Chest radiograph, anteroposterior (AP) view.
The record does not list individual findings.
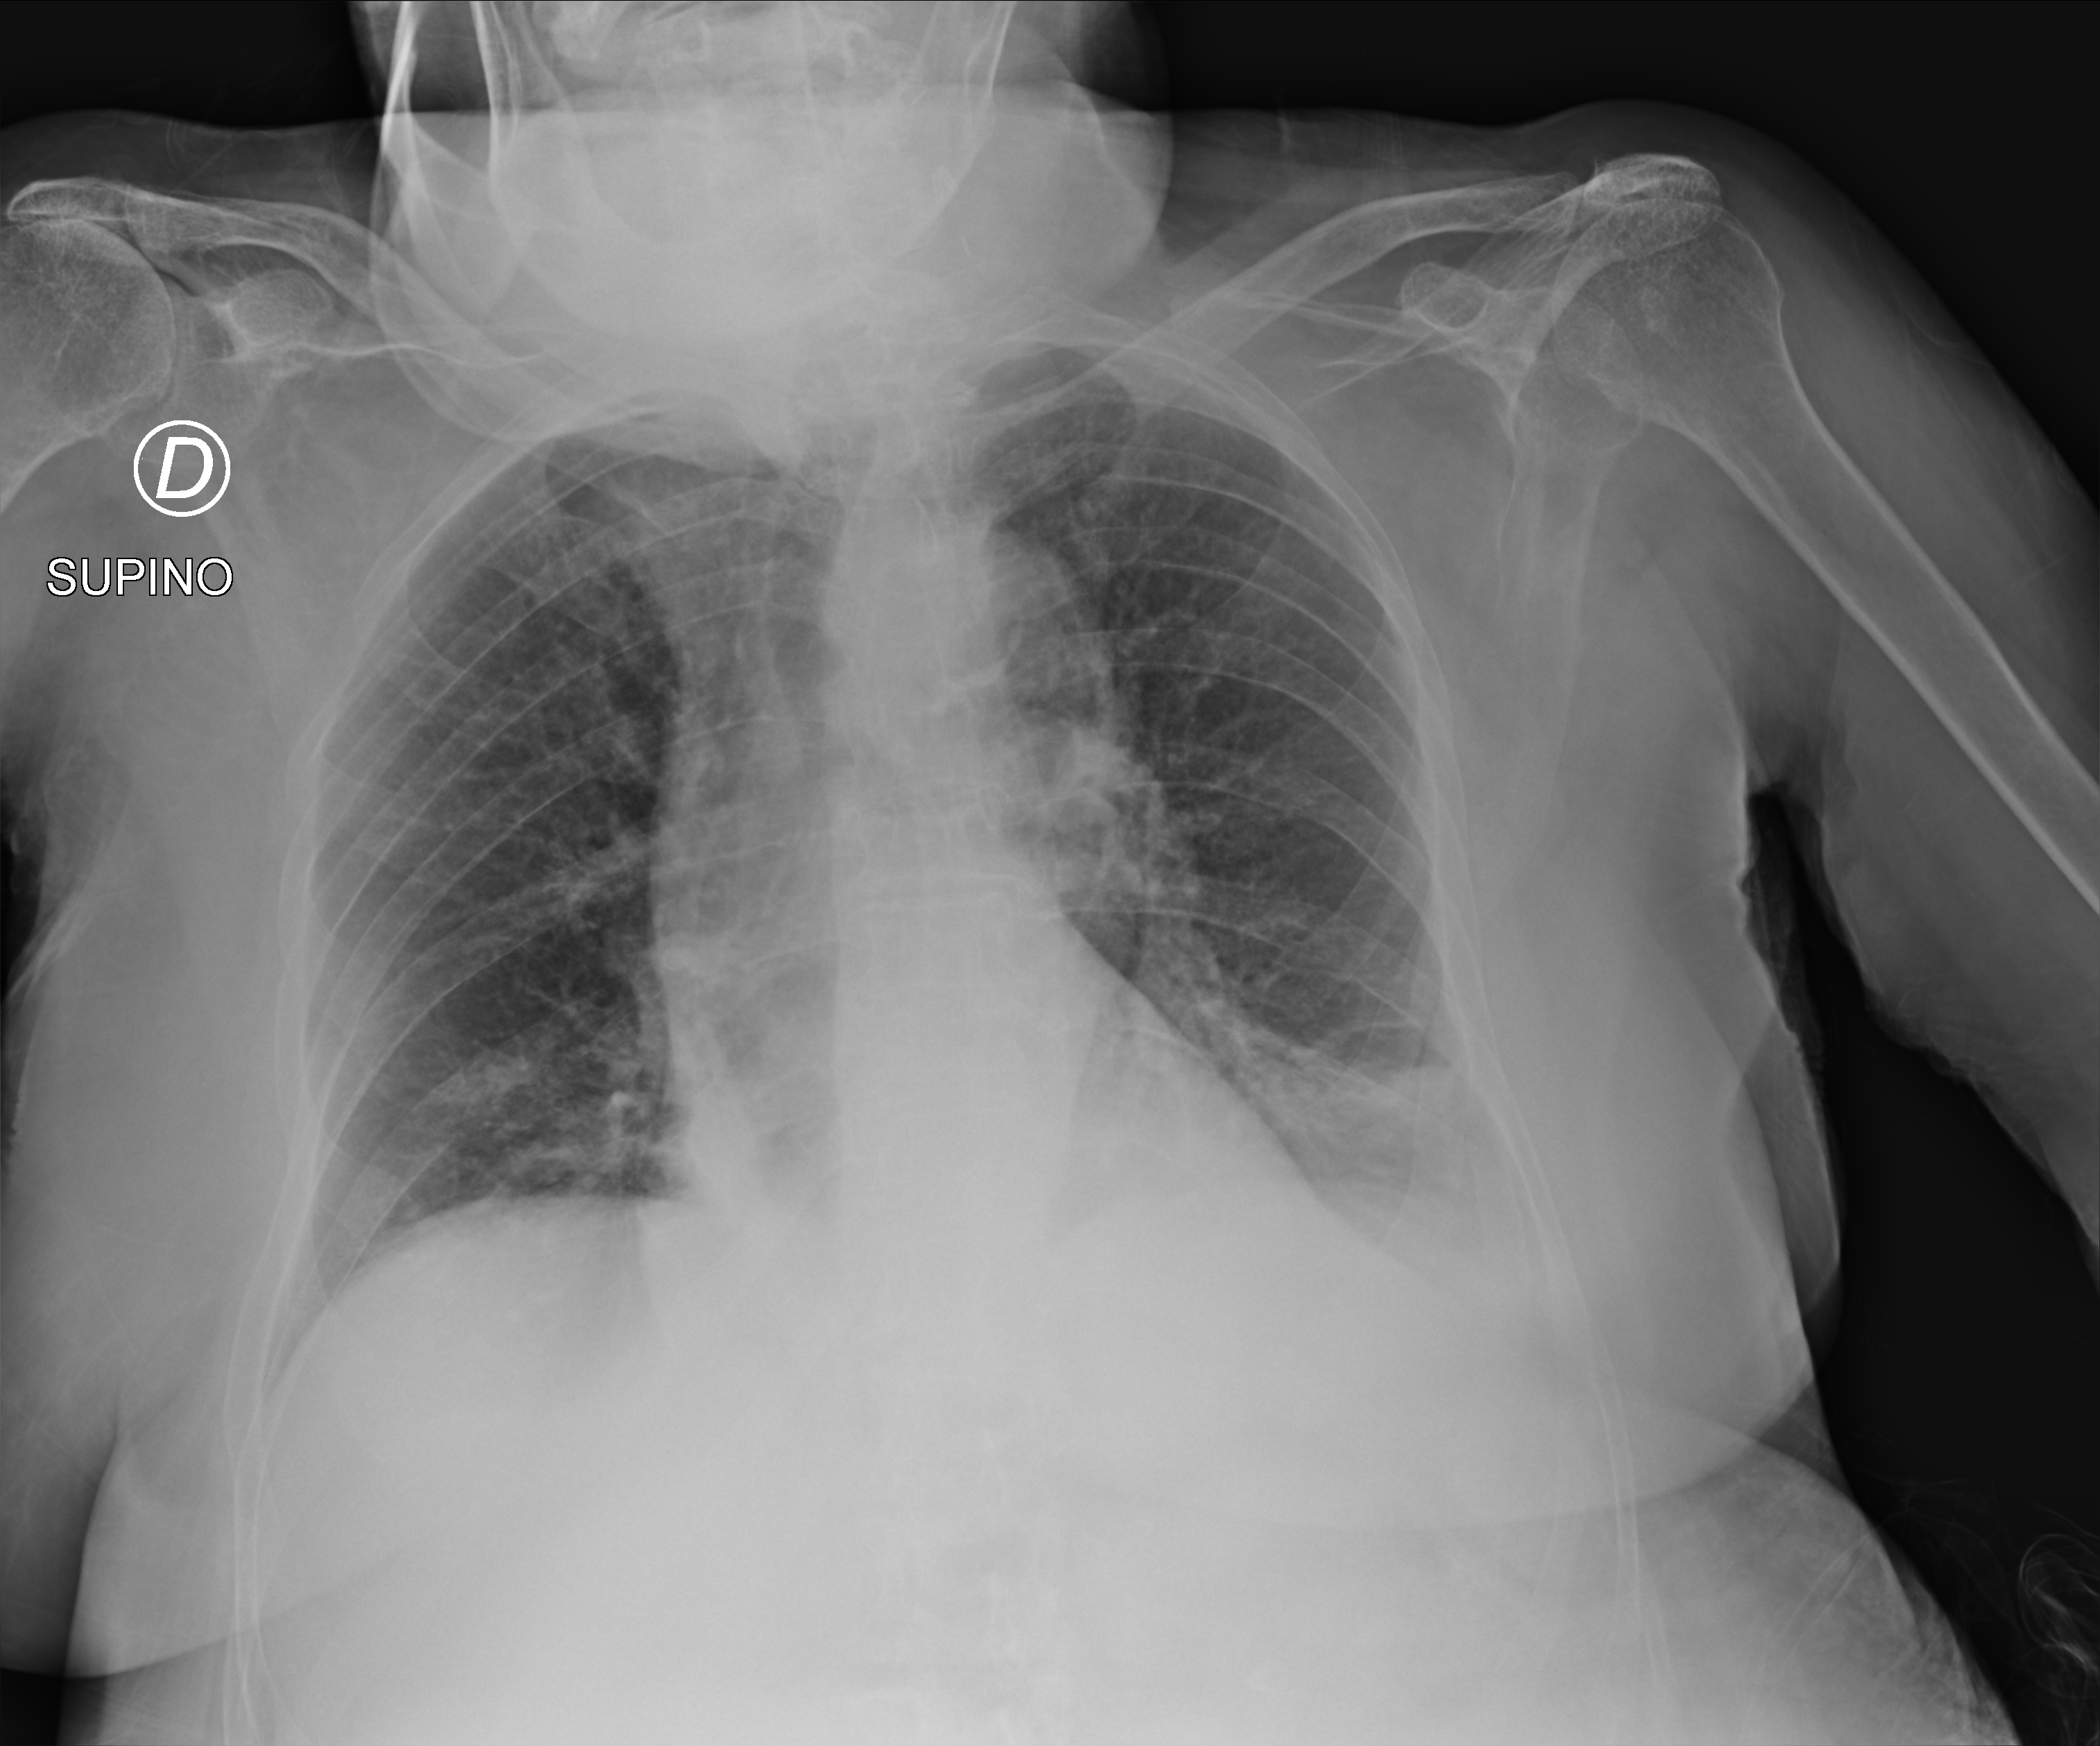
The patient tested negative for COVID-19 on a nasopharyngeal swab.
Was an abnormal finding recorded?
Yes. The examination was classed as showing a radiological finding.